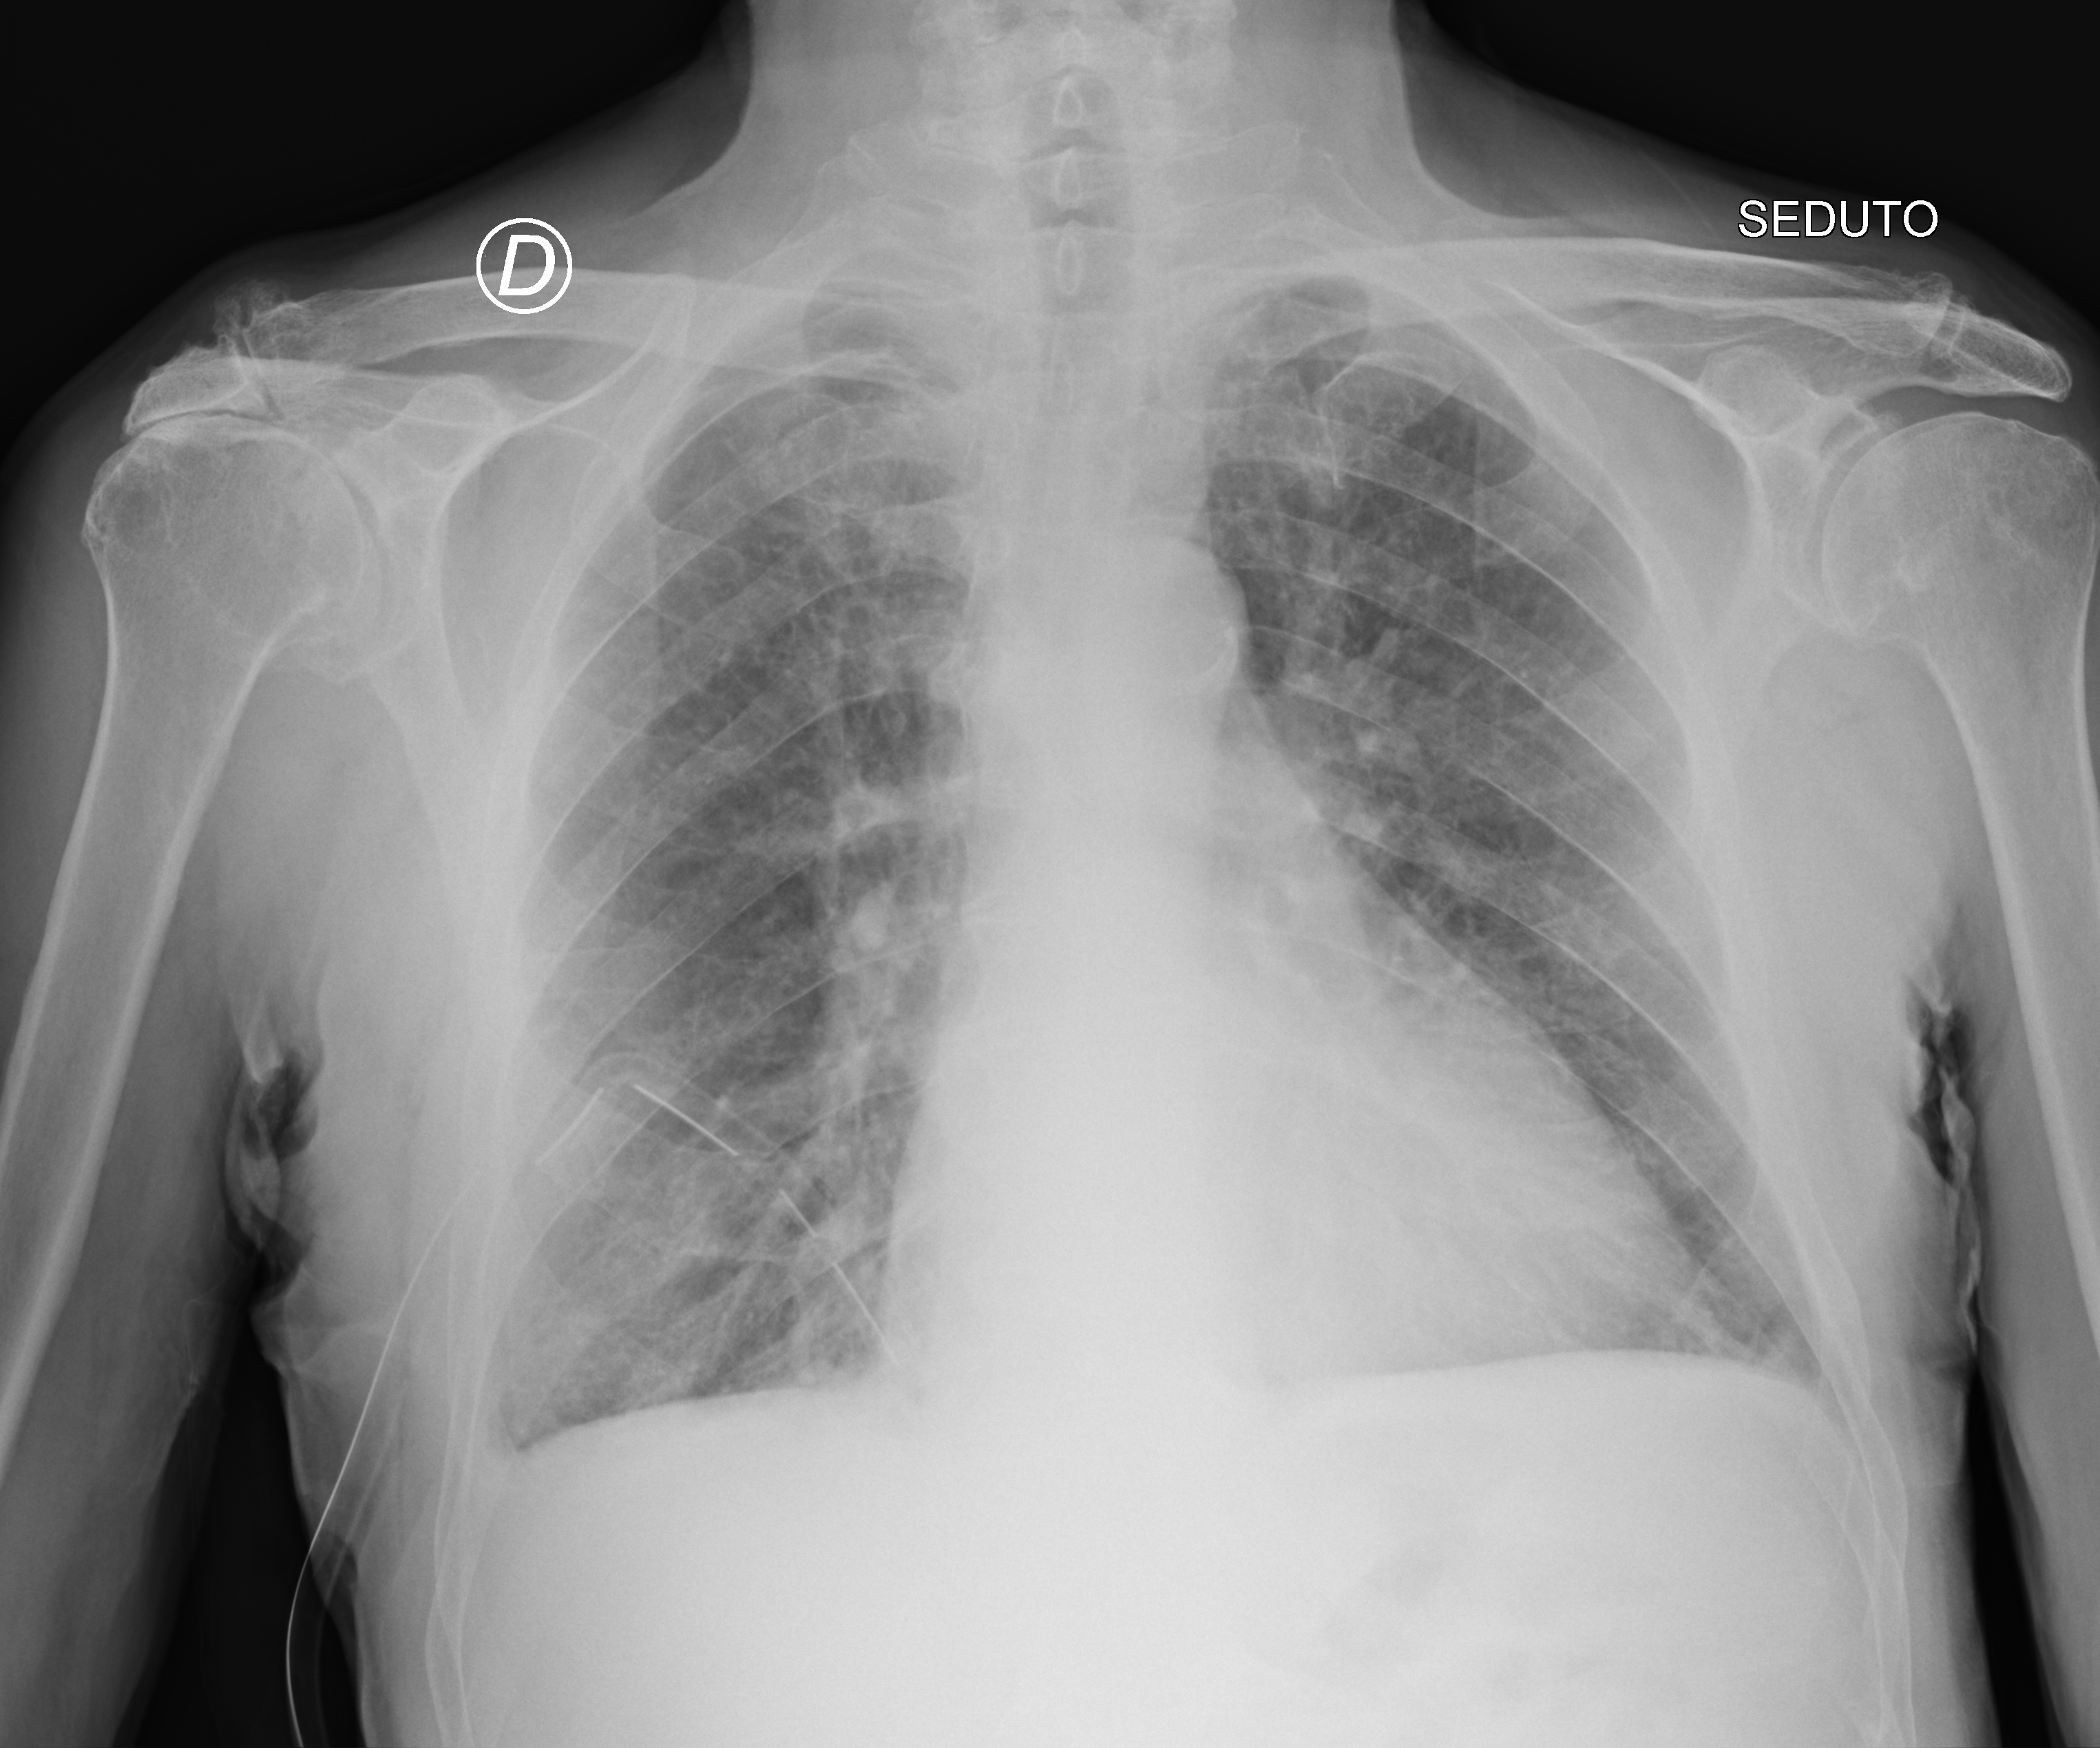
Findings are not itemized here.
Chest radiograph, anteroposterior (AP) view.
COVID-19 swab result:
Negative (virus not detected).
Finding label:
Abnormal (finding recorded).